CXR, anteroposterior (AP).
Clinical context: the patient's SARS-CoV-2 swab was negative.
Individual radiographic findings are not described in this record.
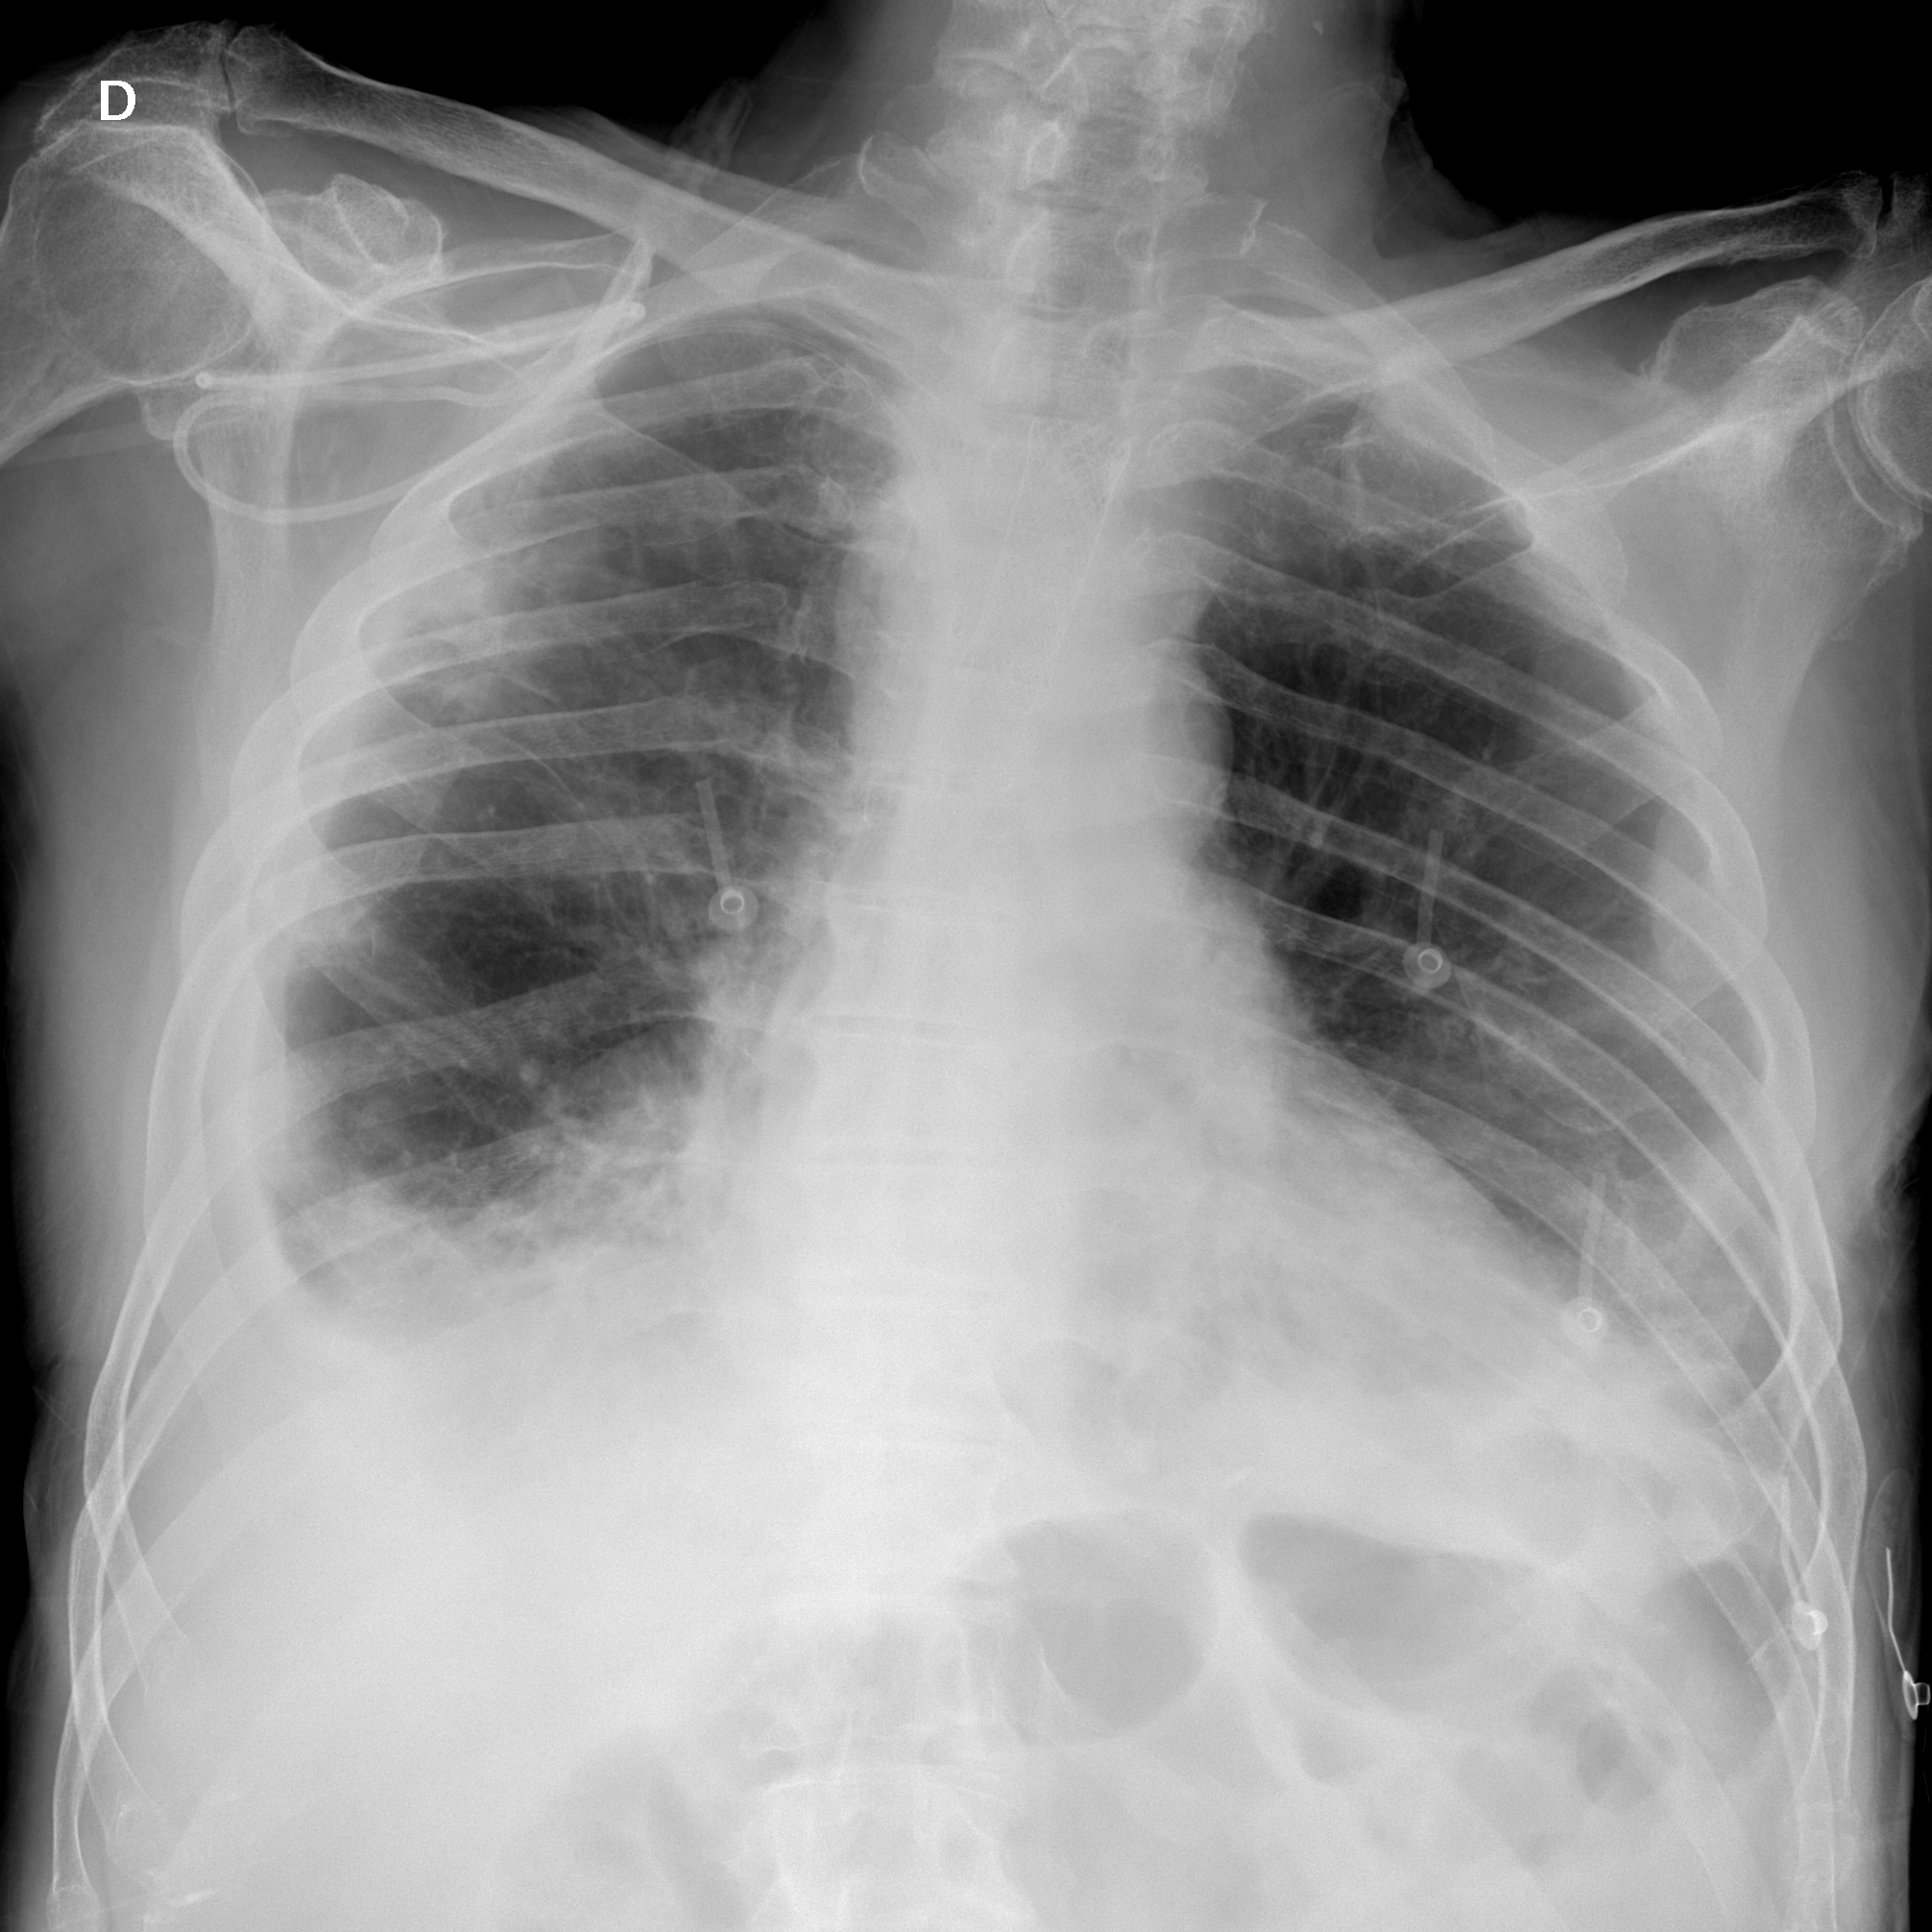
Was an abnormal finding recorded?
Yes. The examination was labelled abnormal.